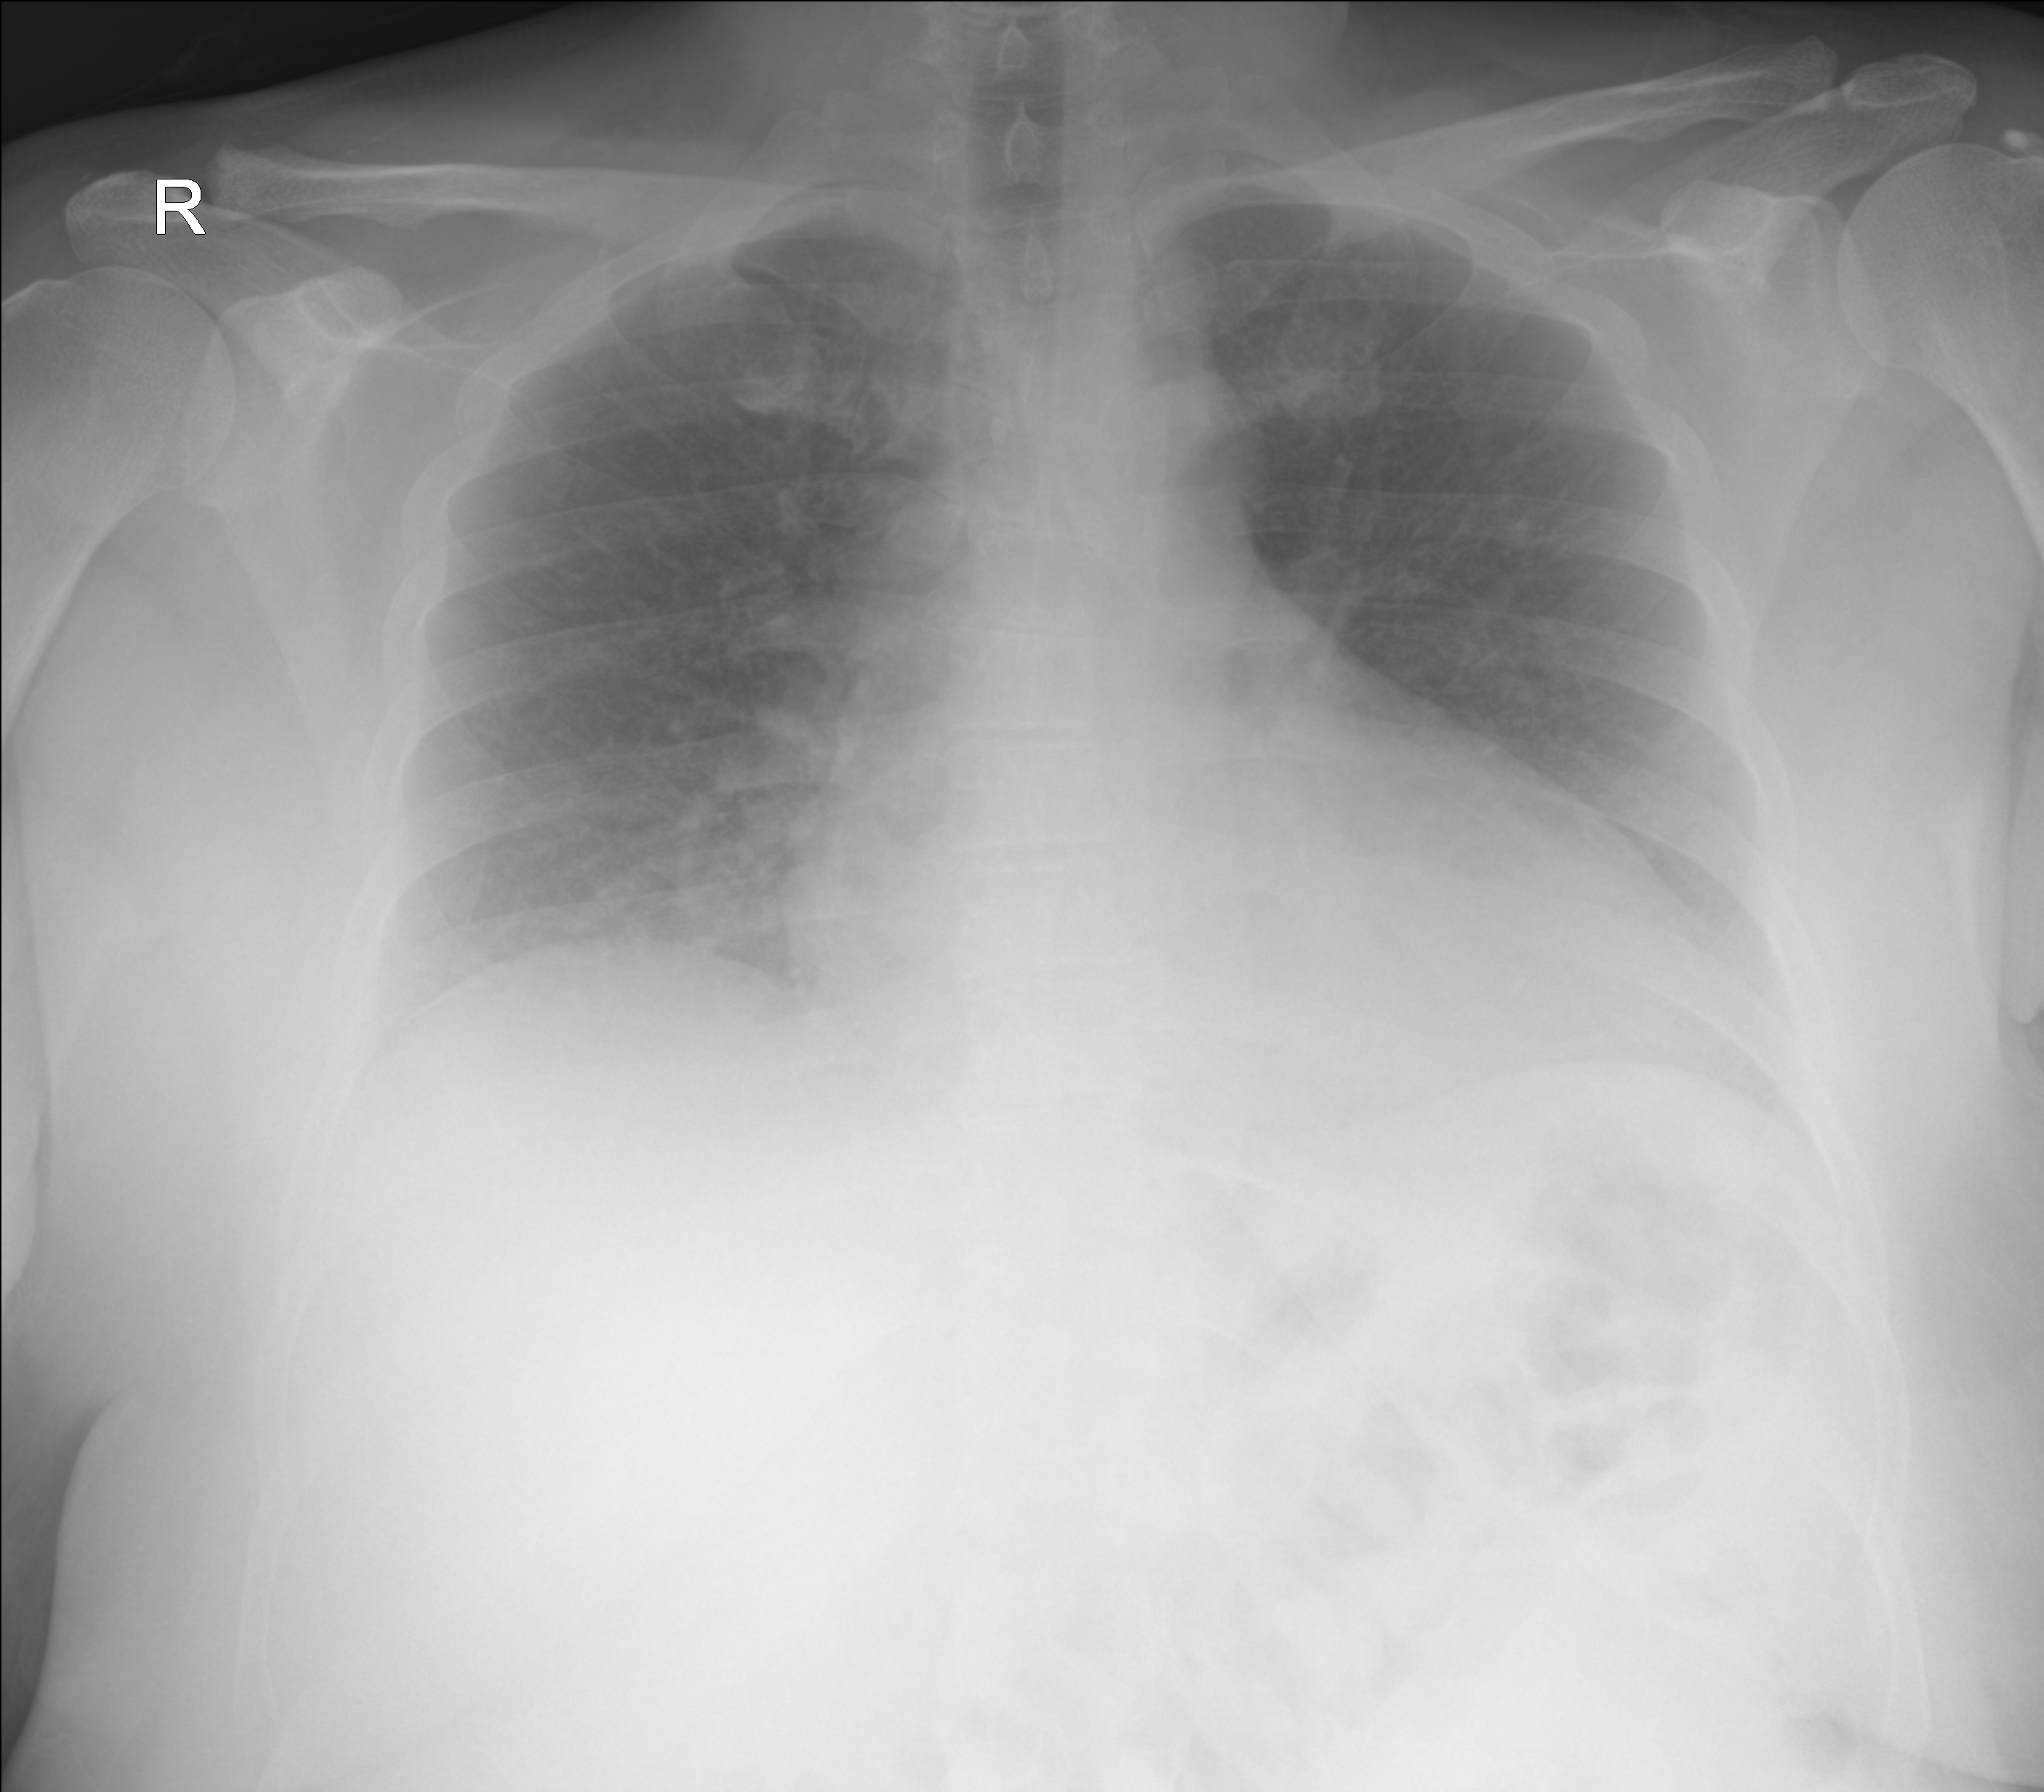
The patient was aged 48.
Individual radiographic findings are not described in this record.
Examination: chest radiograph
Projection: AP (anteroposterior)
Sex: female
COVID-19 swab: negative